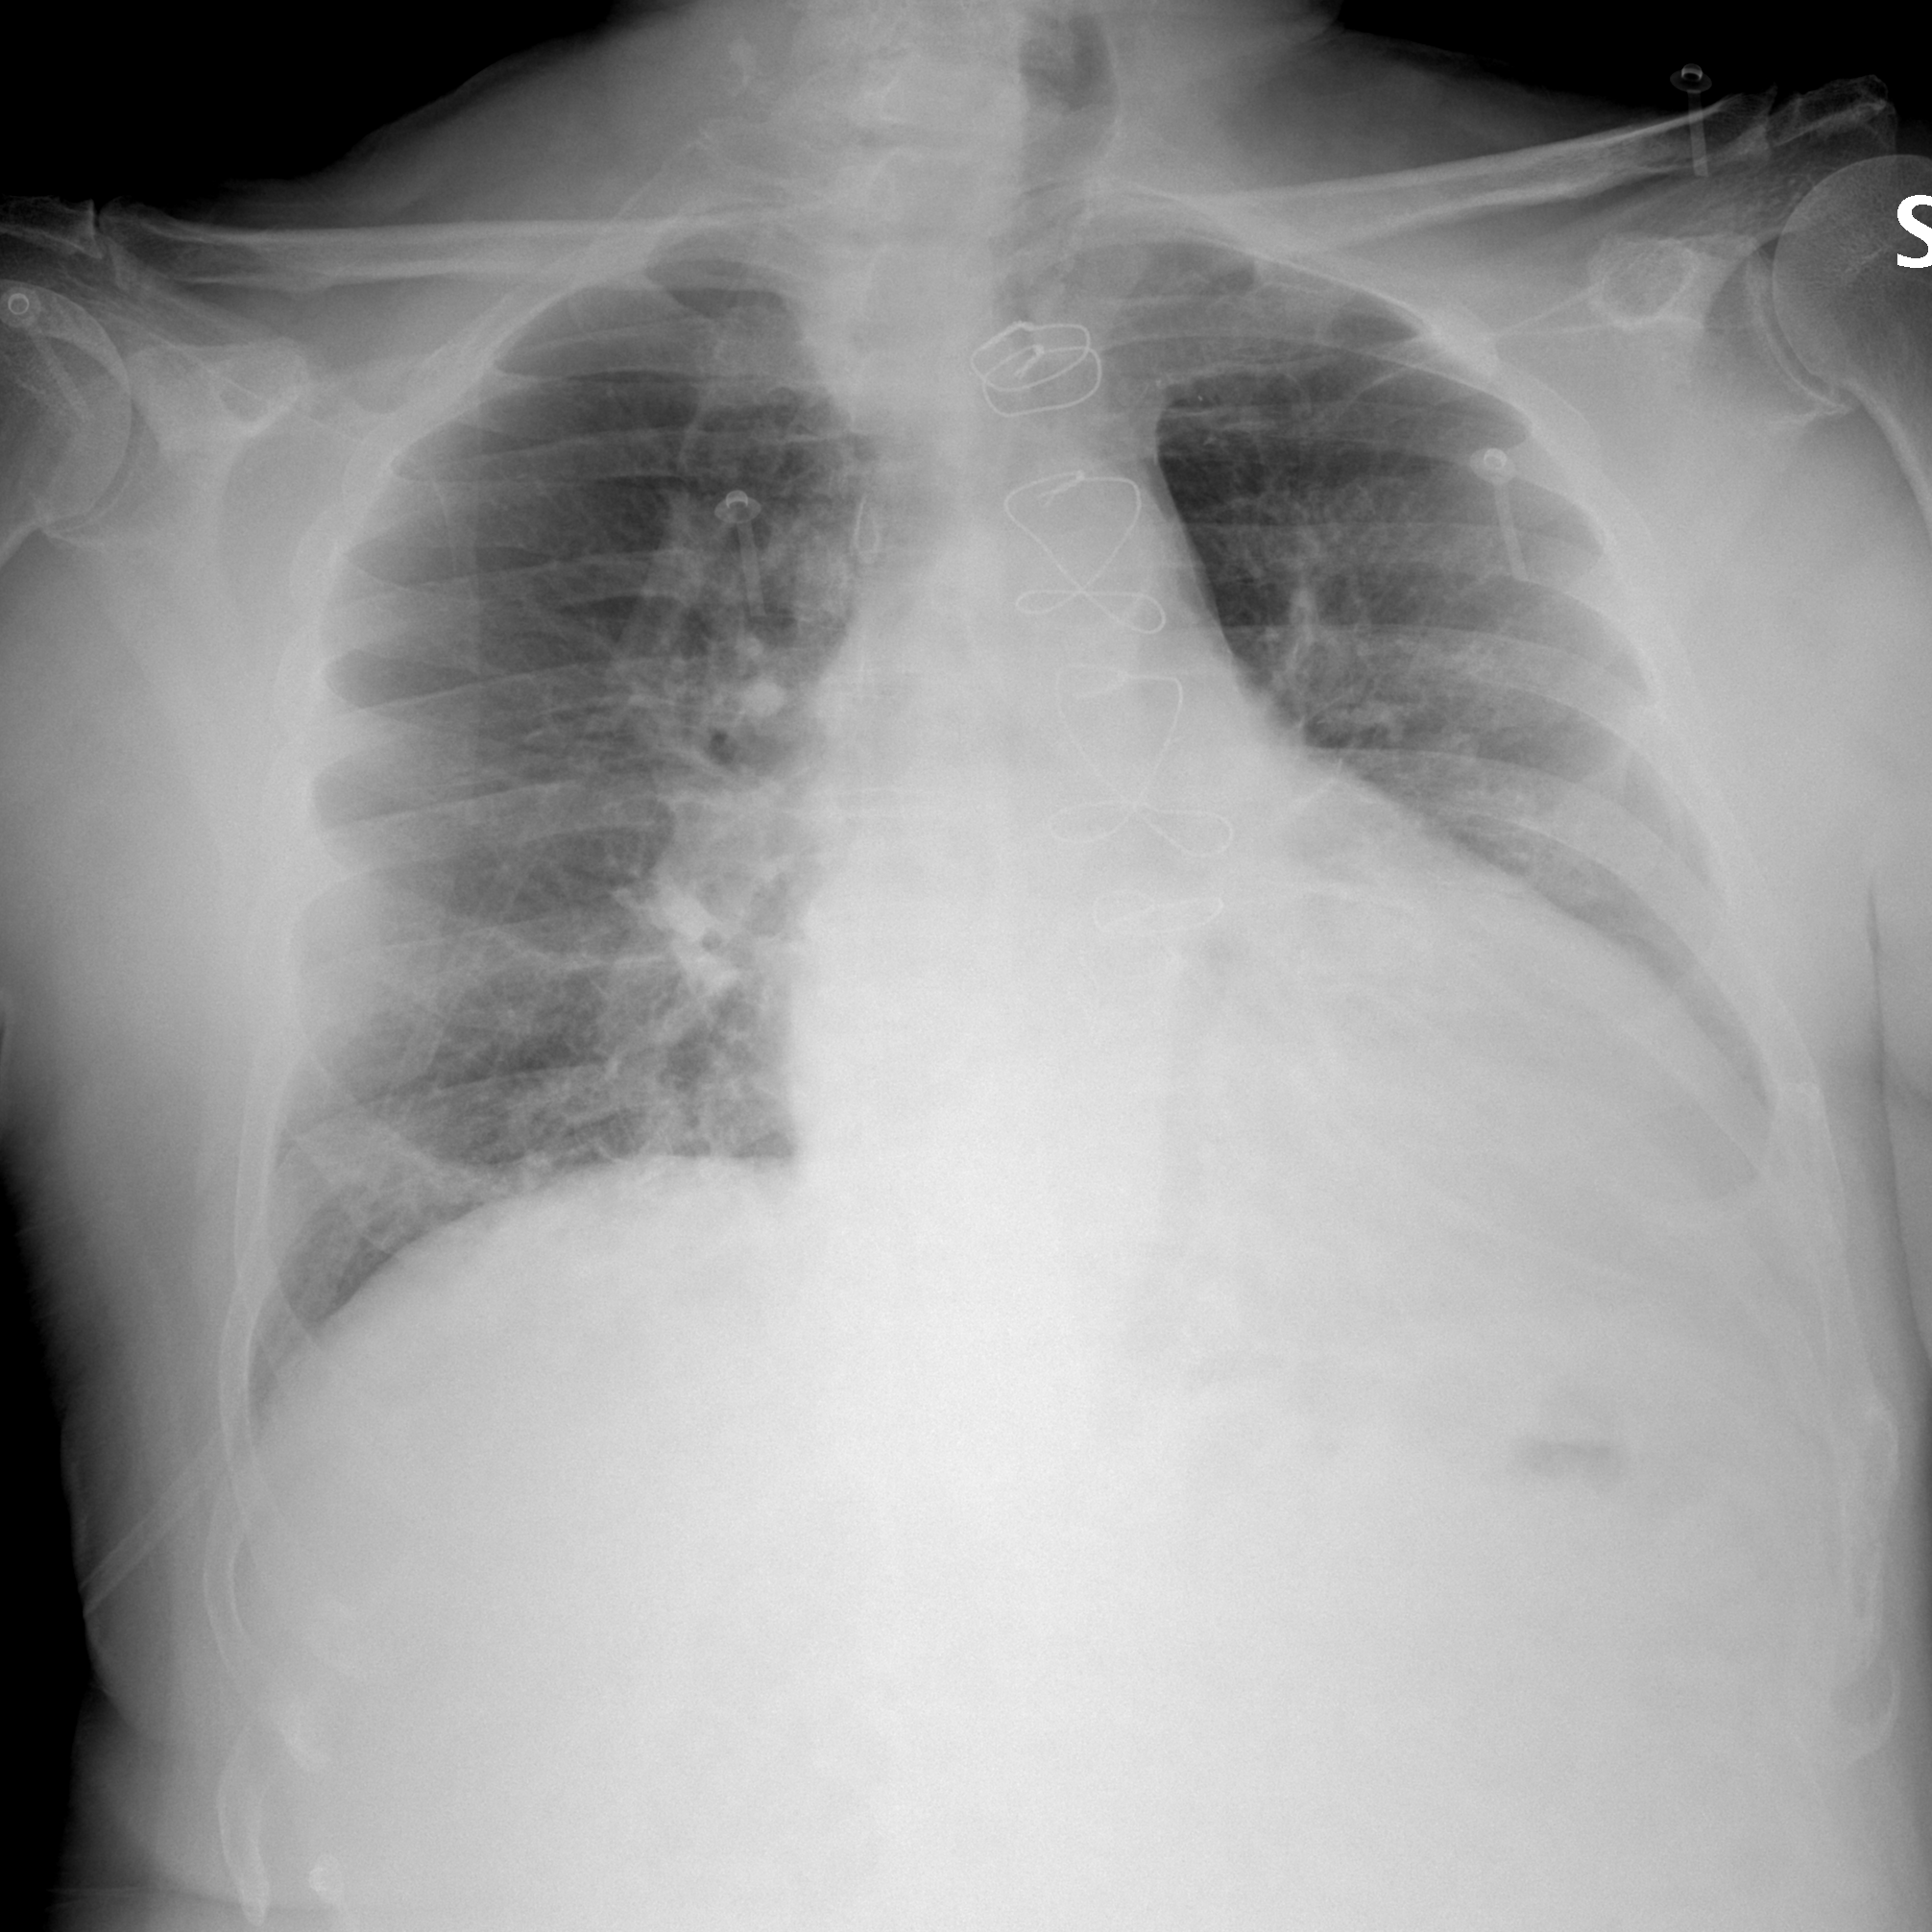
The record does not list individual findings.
Radiograph of the thorax, AP (anteroposterior) projection.
Laboratory testing of a nasopharyngeal swab was positive for SARS-CoV-2.